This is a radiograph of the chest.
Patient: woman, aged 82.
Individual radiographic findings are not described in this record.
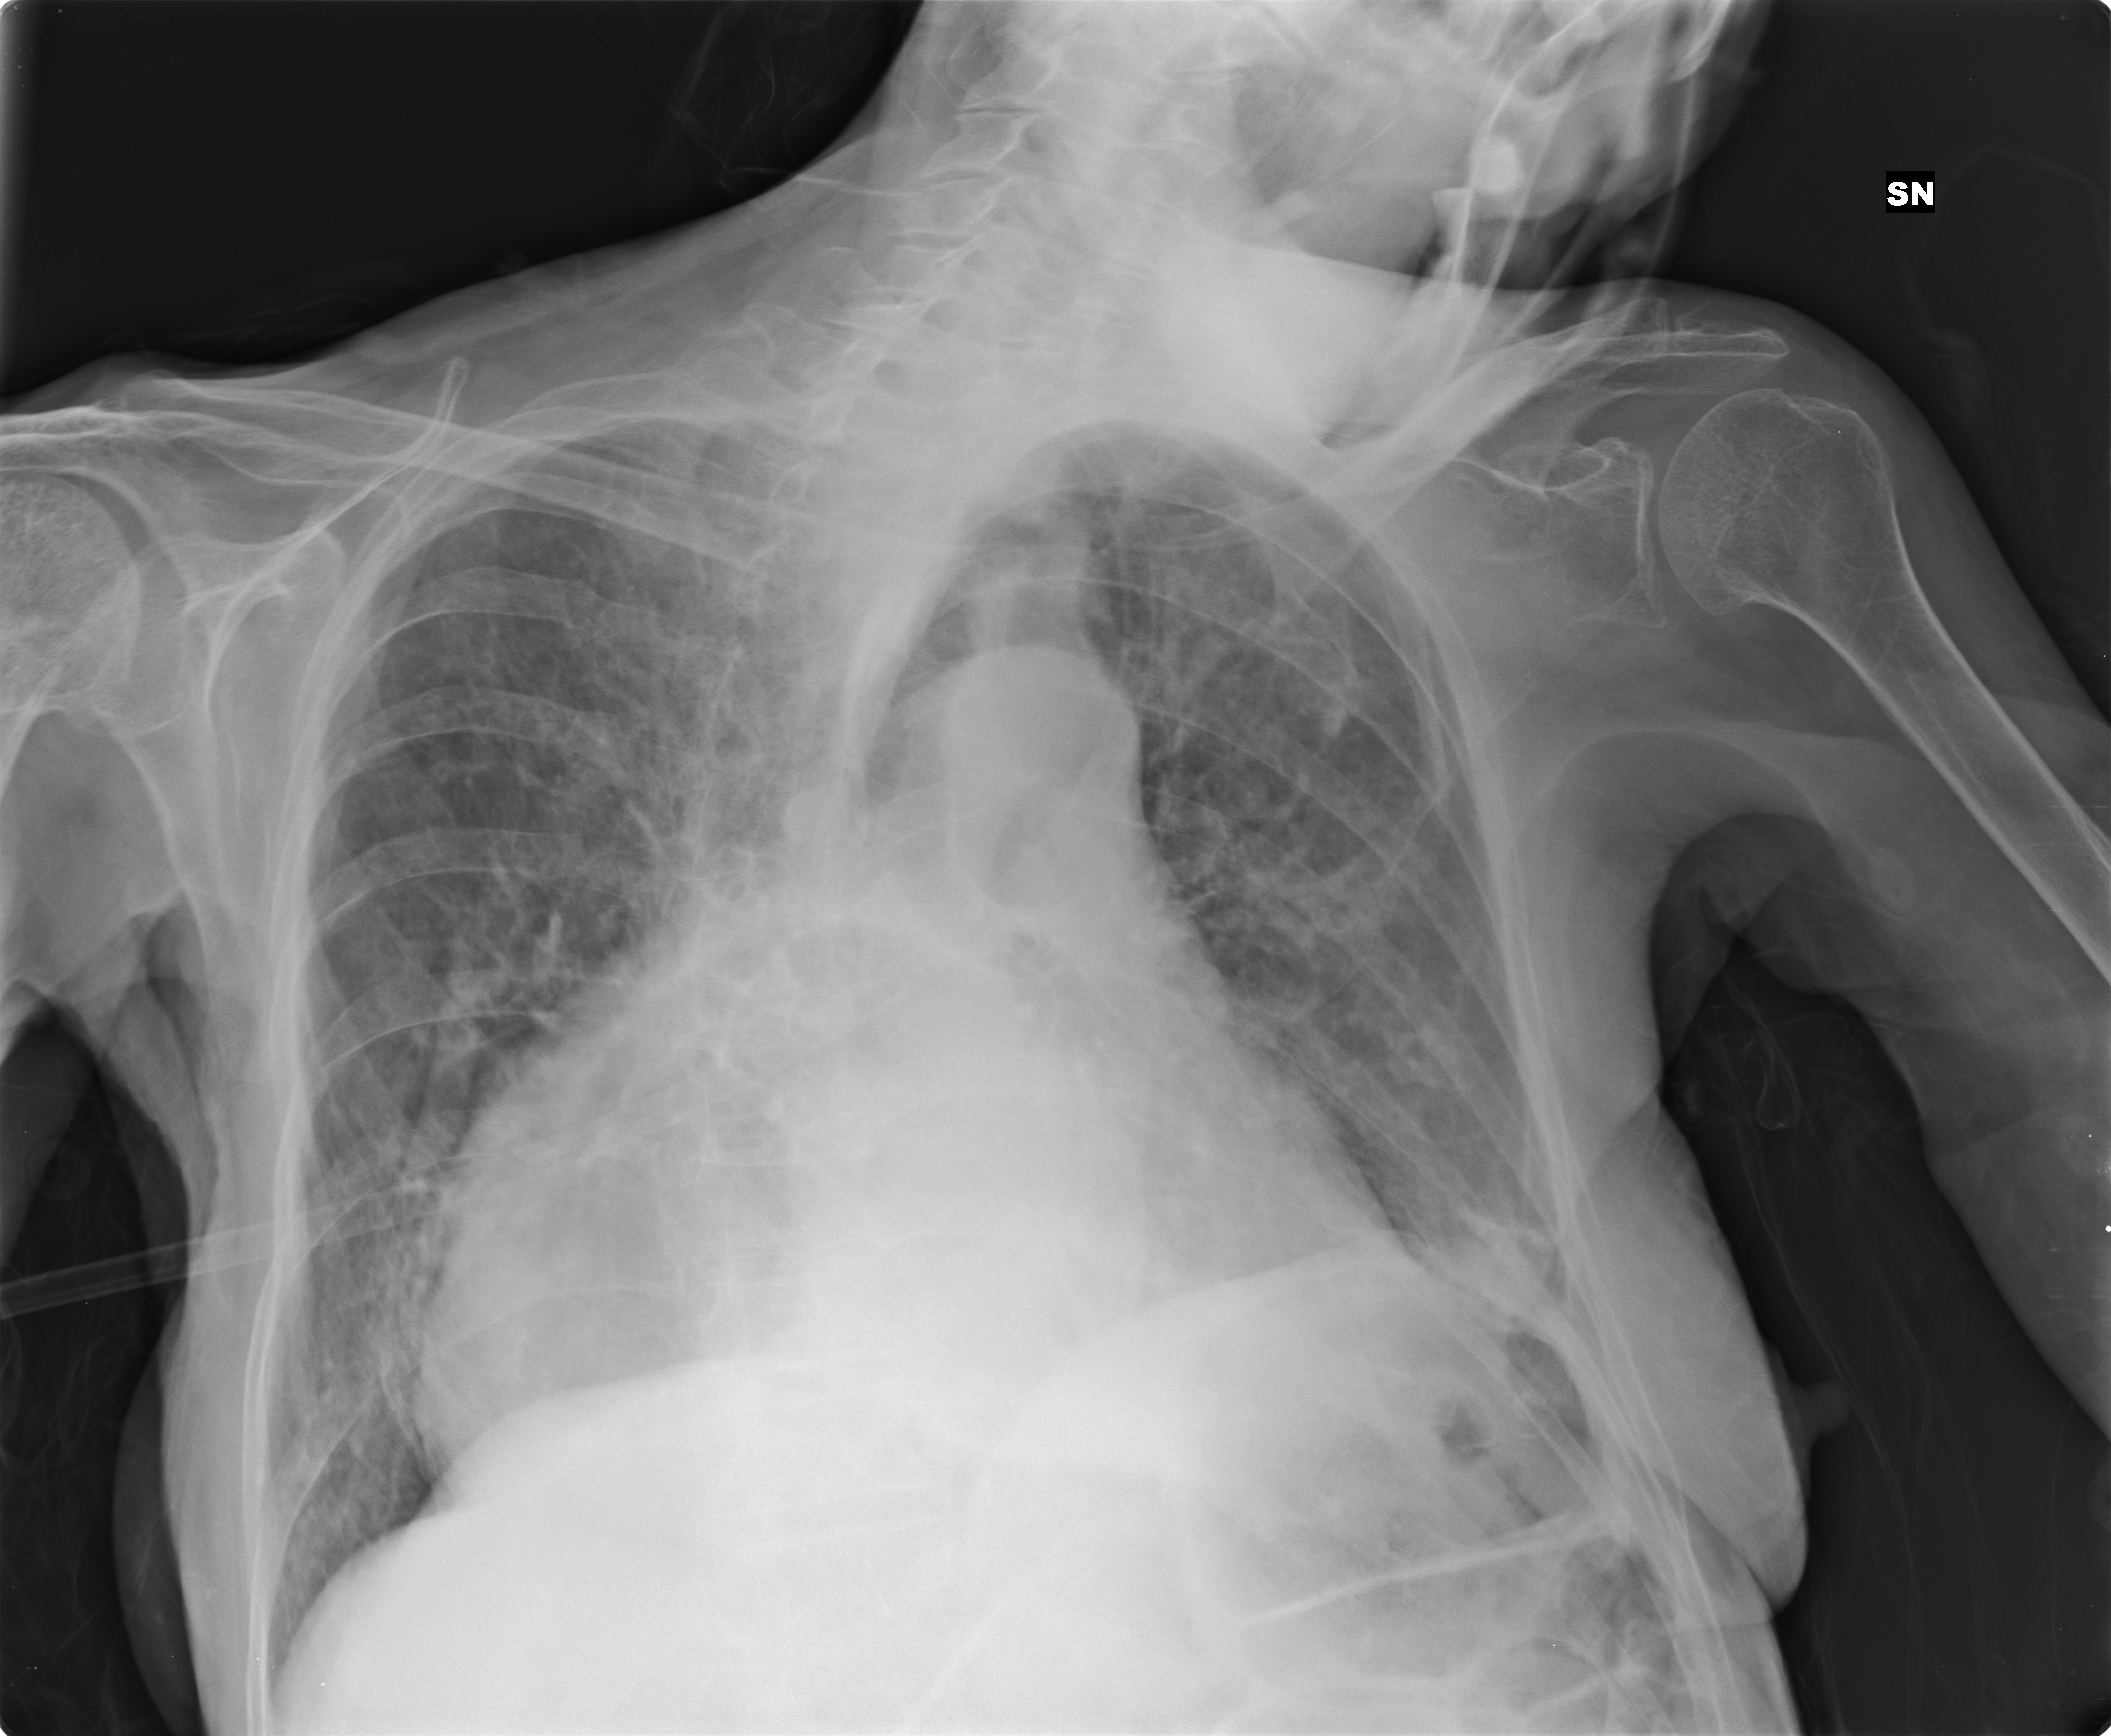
LABORATORY (SARS-CoV-2, nasopharyngeal swab):
Negative (virus not detected).